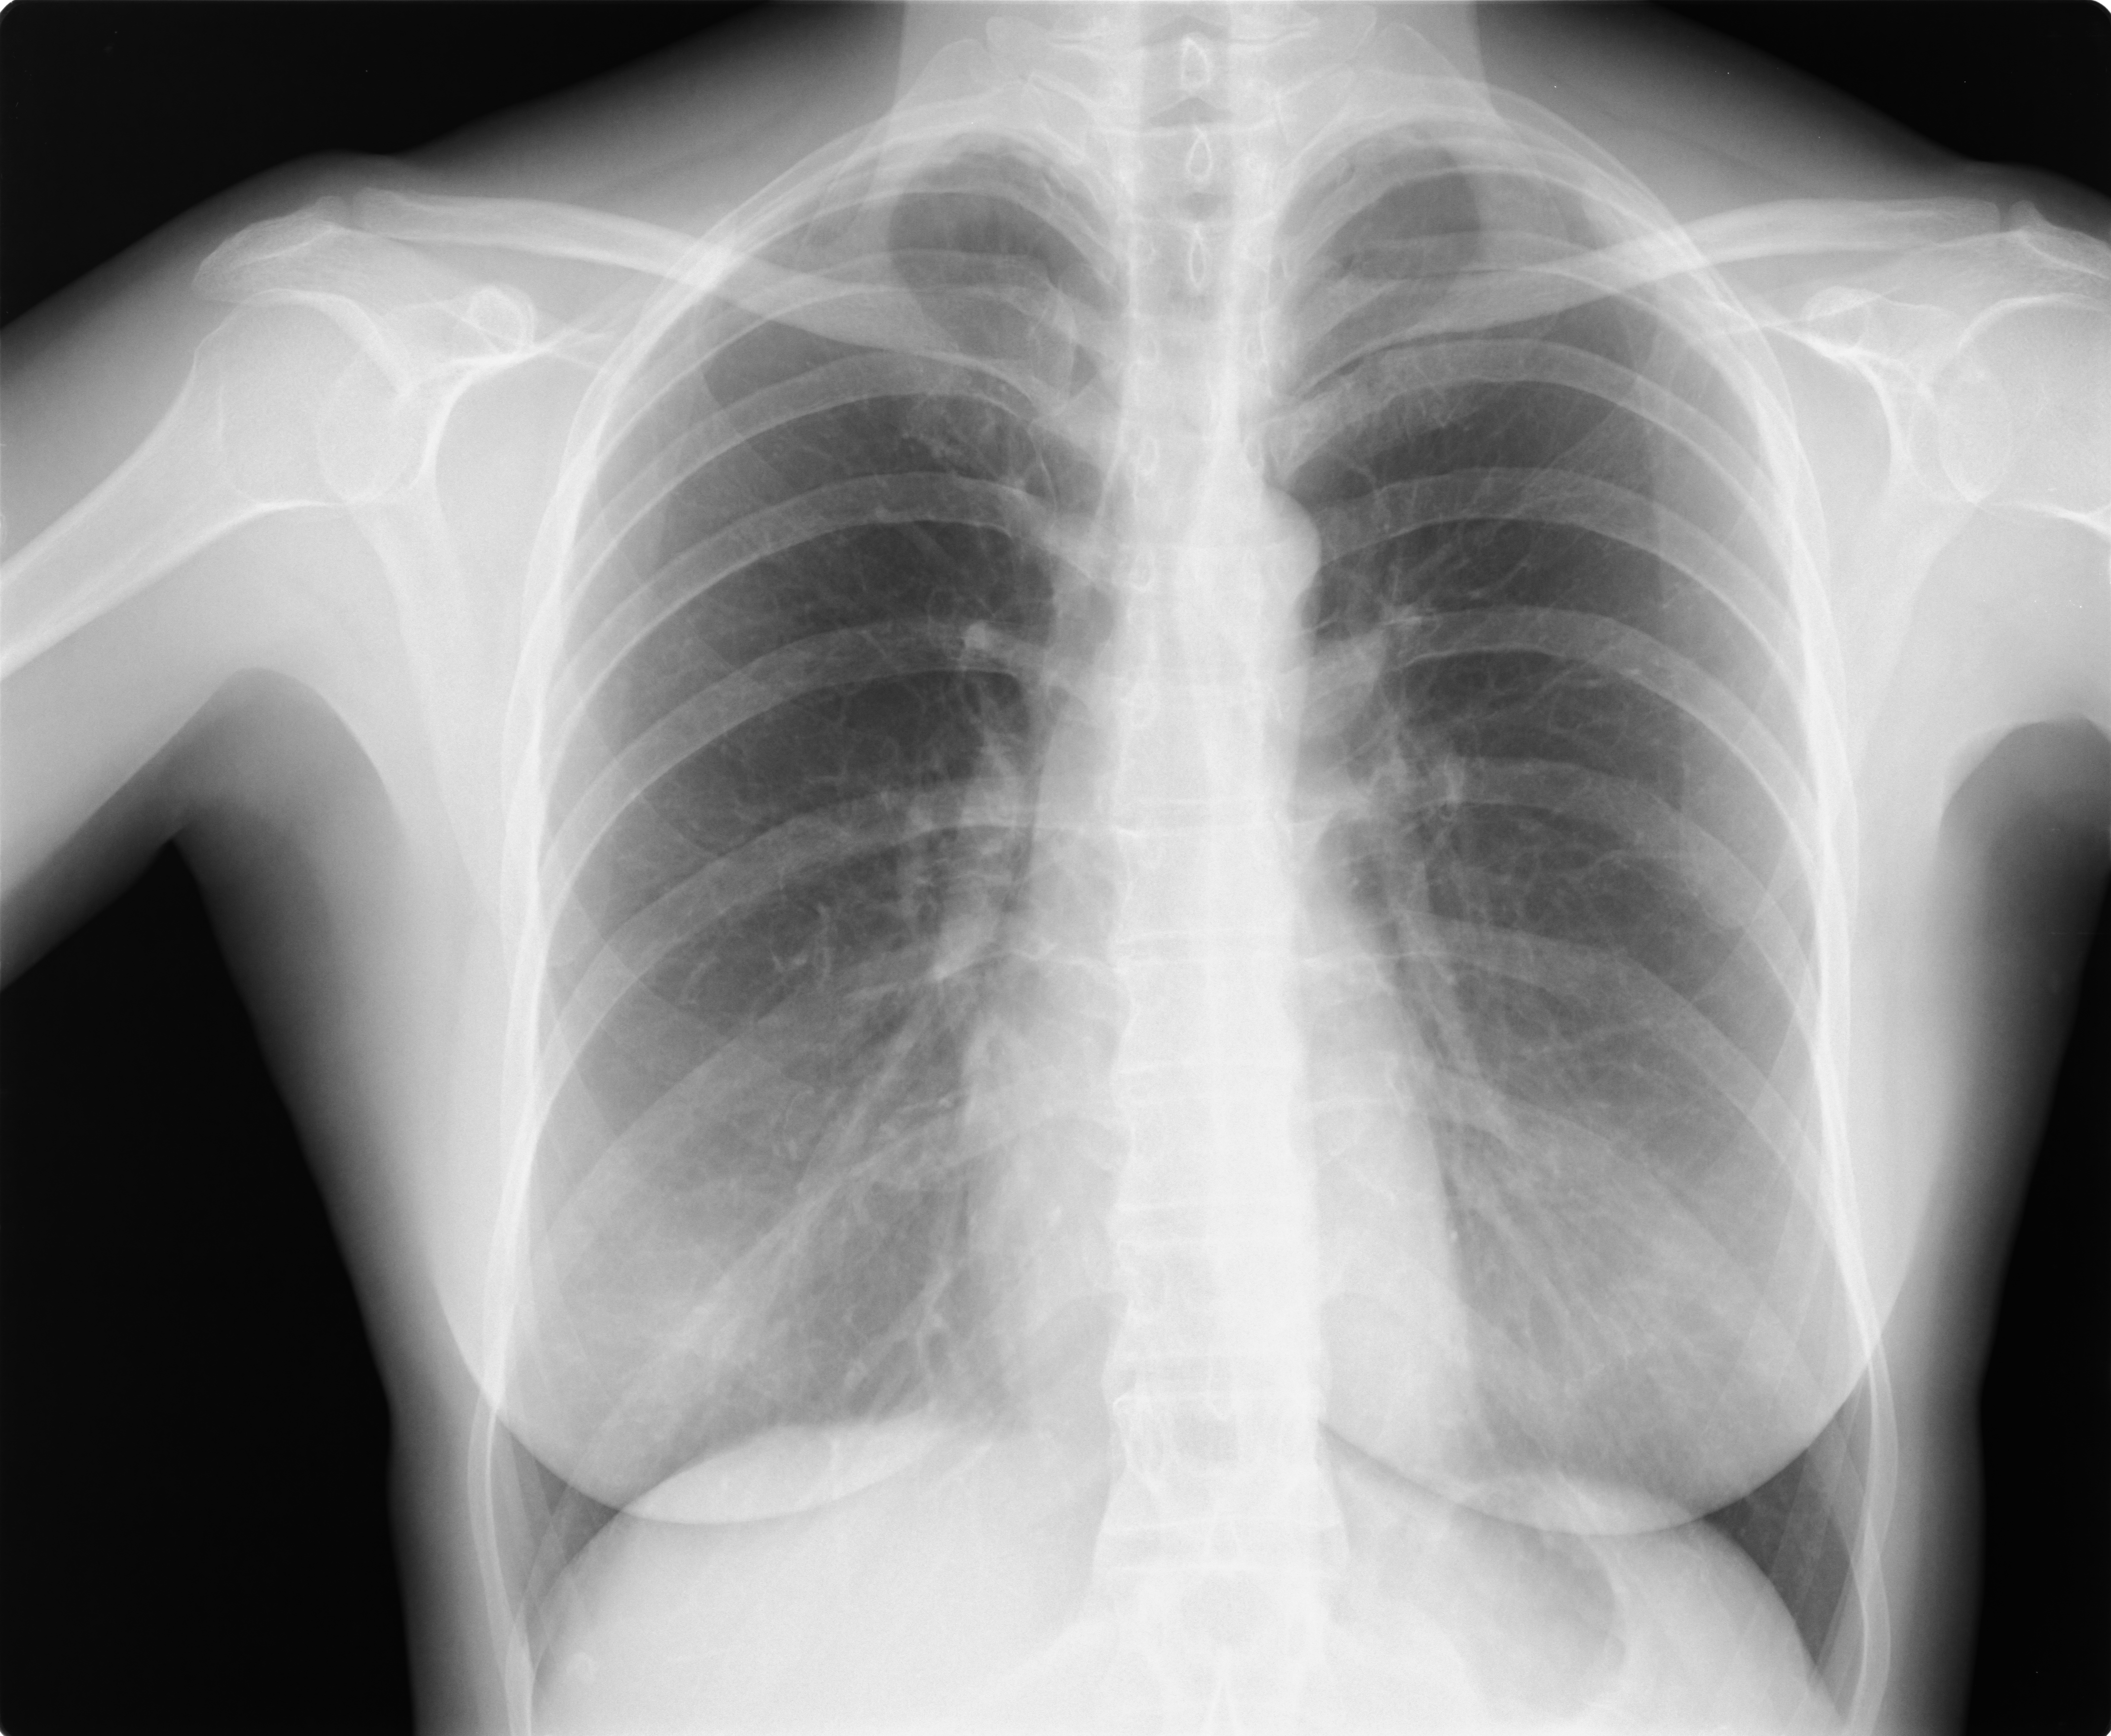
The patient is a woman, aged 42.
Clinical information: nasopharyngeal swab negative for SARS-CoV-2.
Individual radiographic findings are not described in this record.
Chest X-ray.
The radiologists saw no apparent lung abnormality.